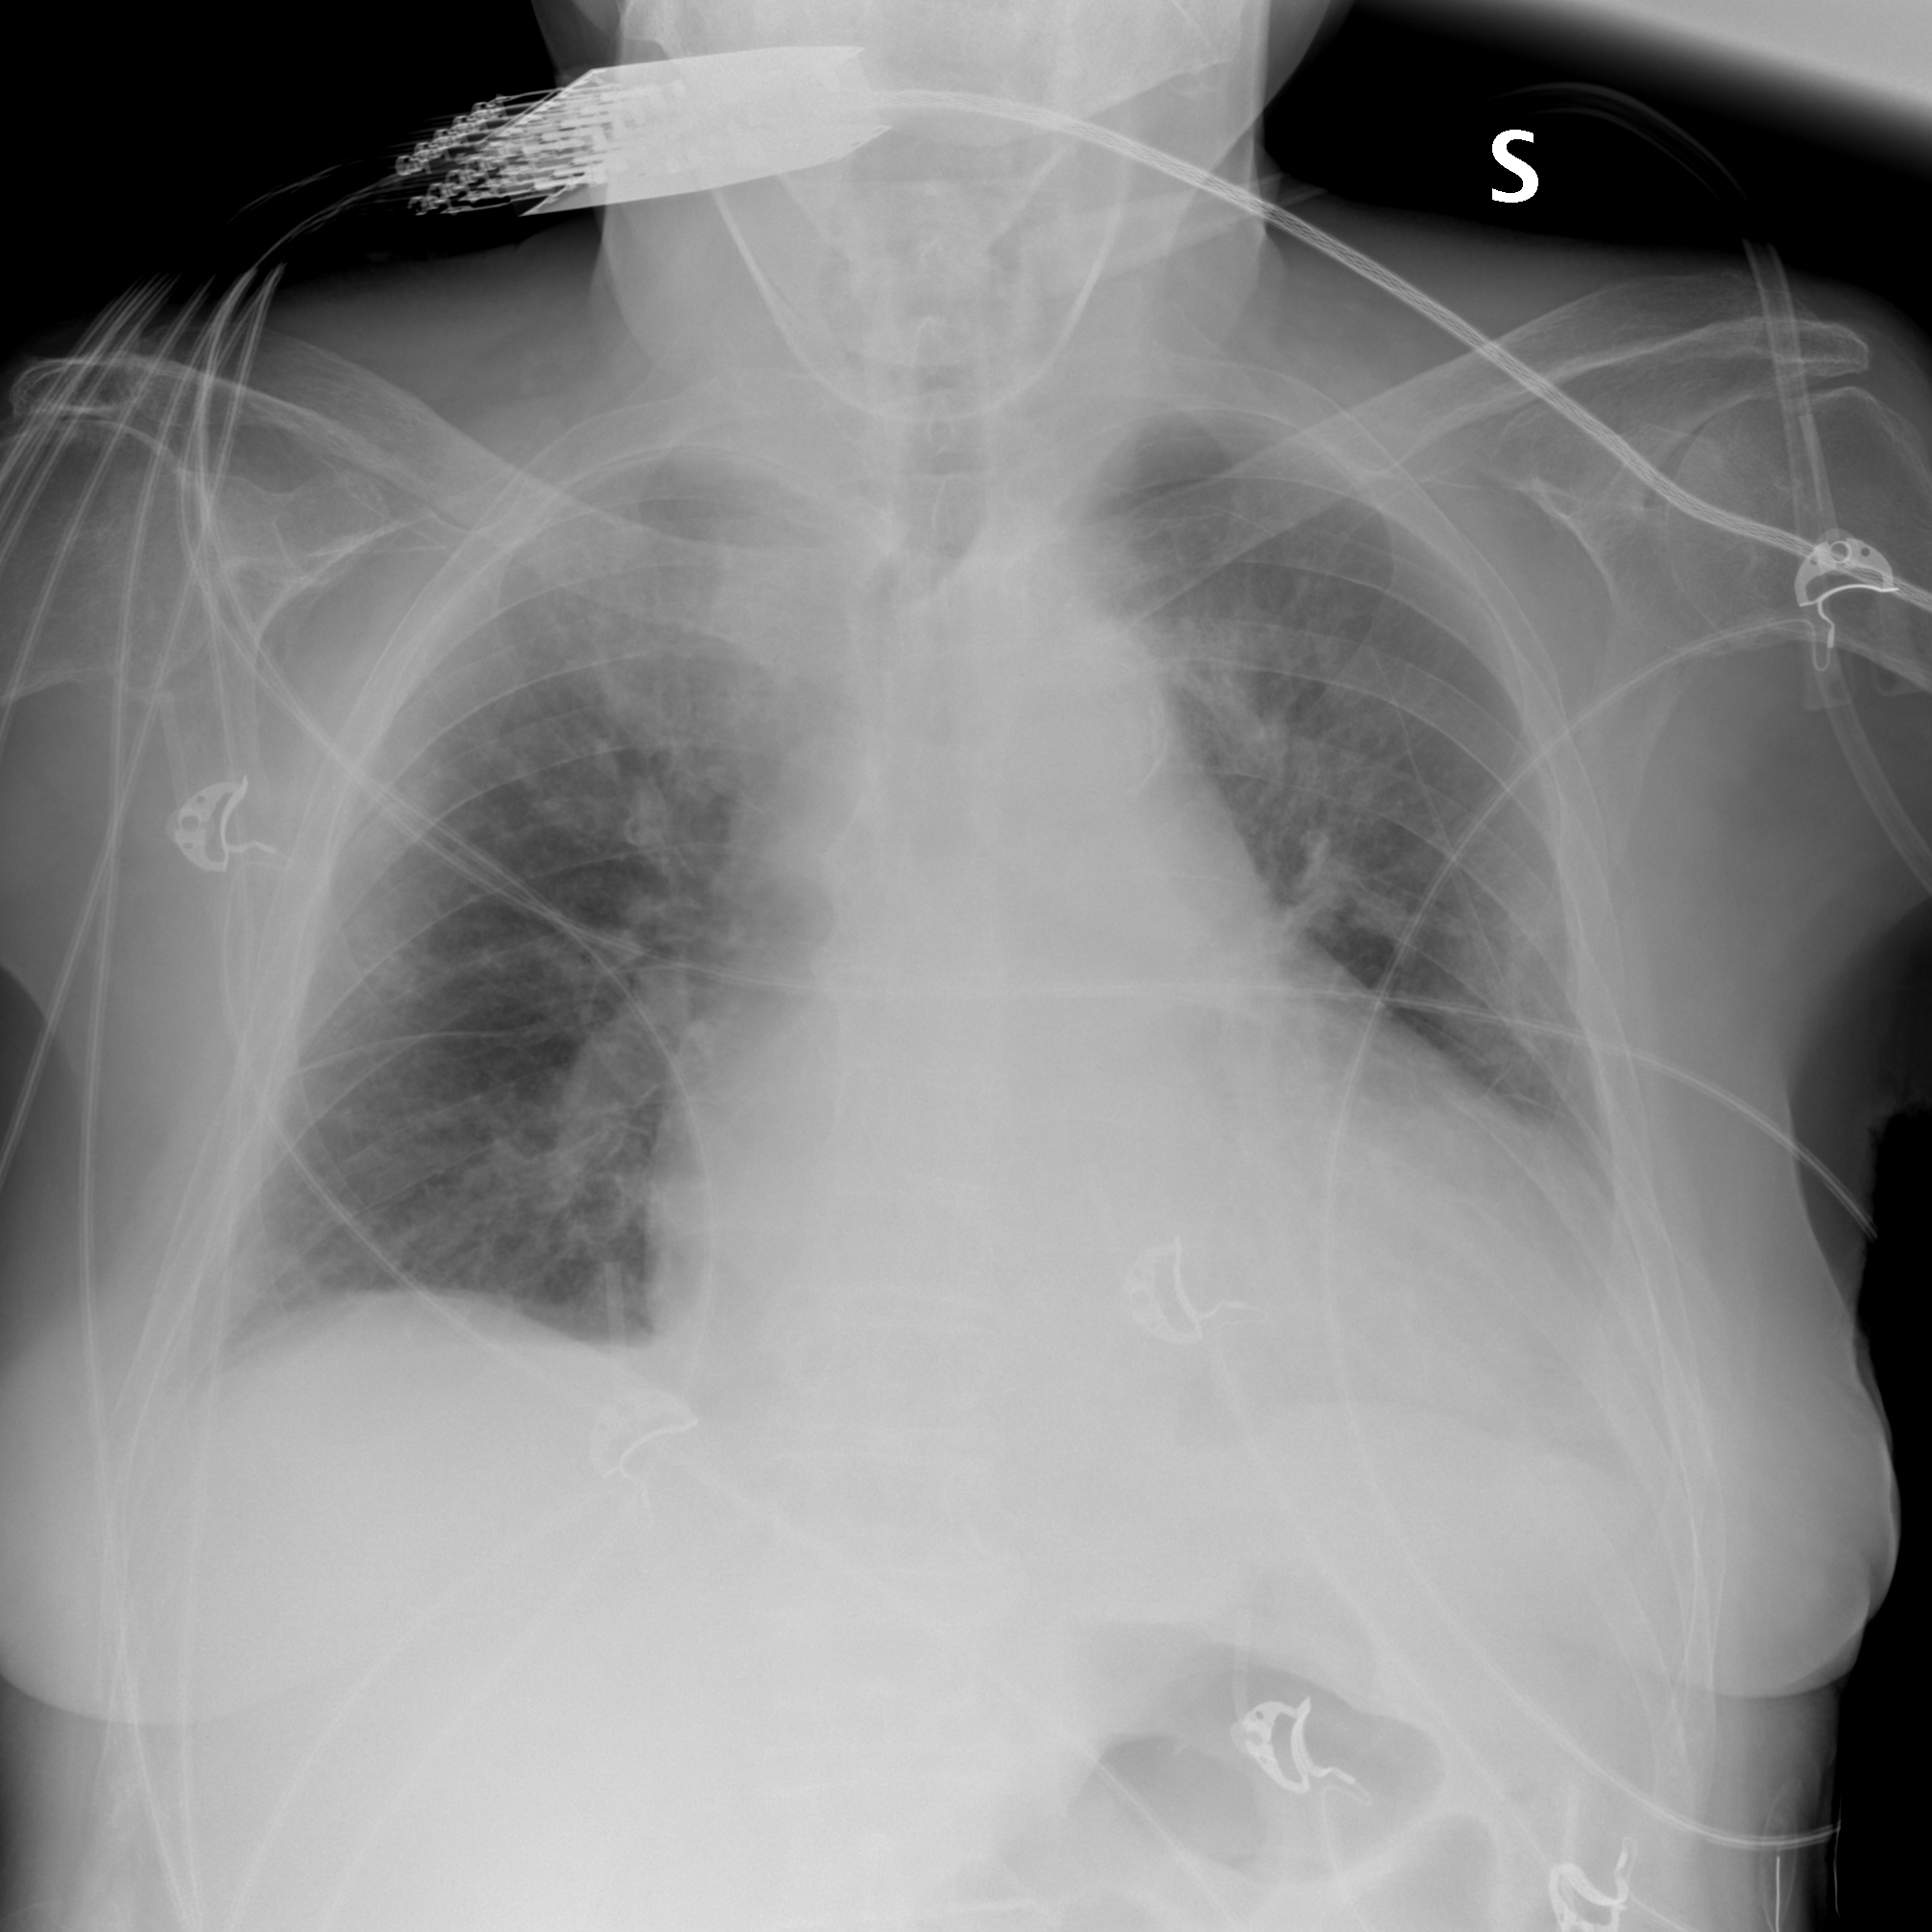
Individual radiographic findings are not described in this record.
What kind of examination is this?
Plain film of the chest, AP (anteroposterior) view.
A nasopharyngeal swab confirmed SARS-CoV-2 infection in this patient.